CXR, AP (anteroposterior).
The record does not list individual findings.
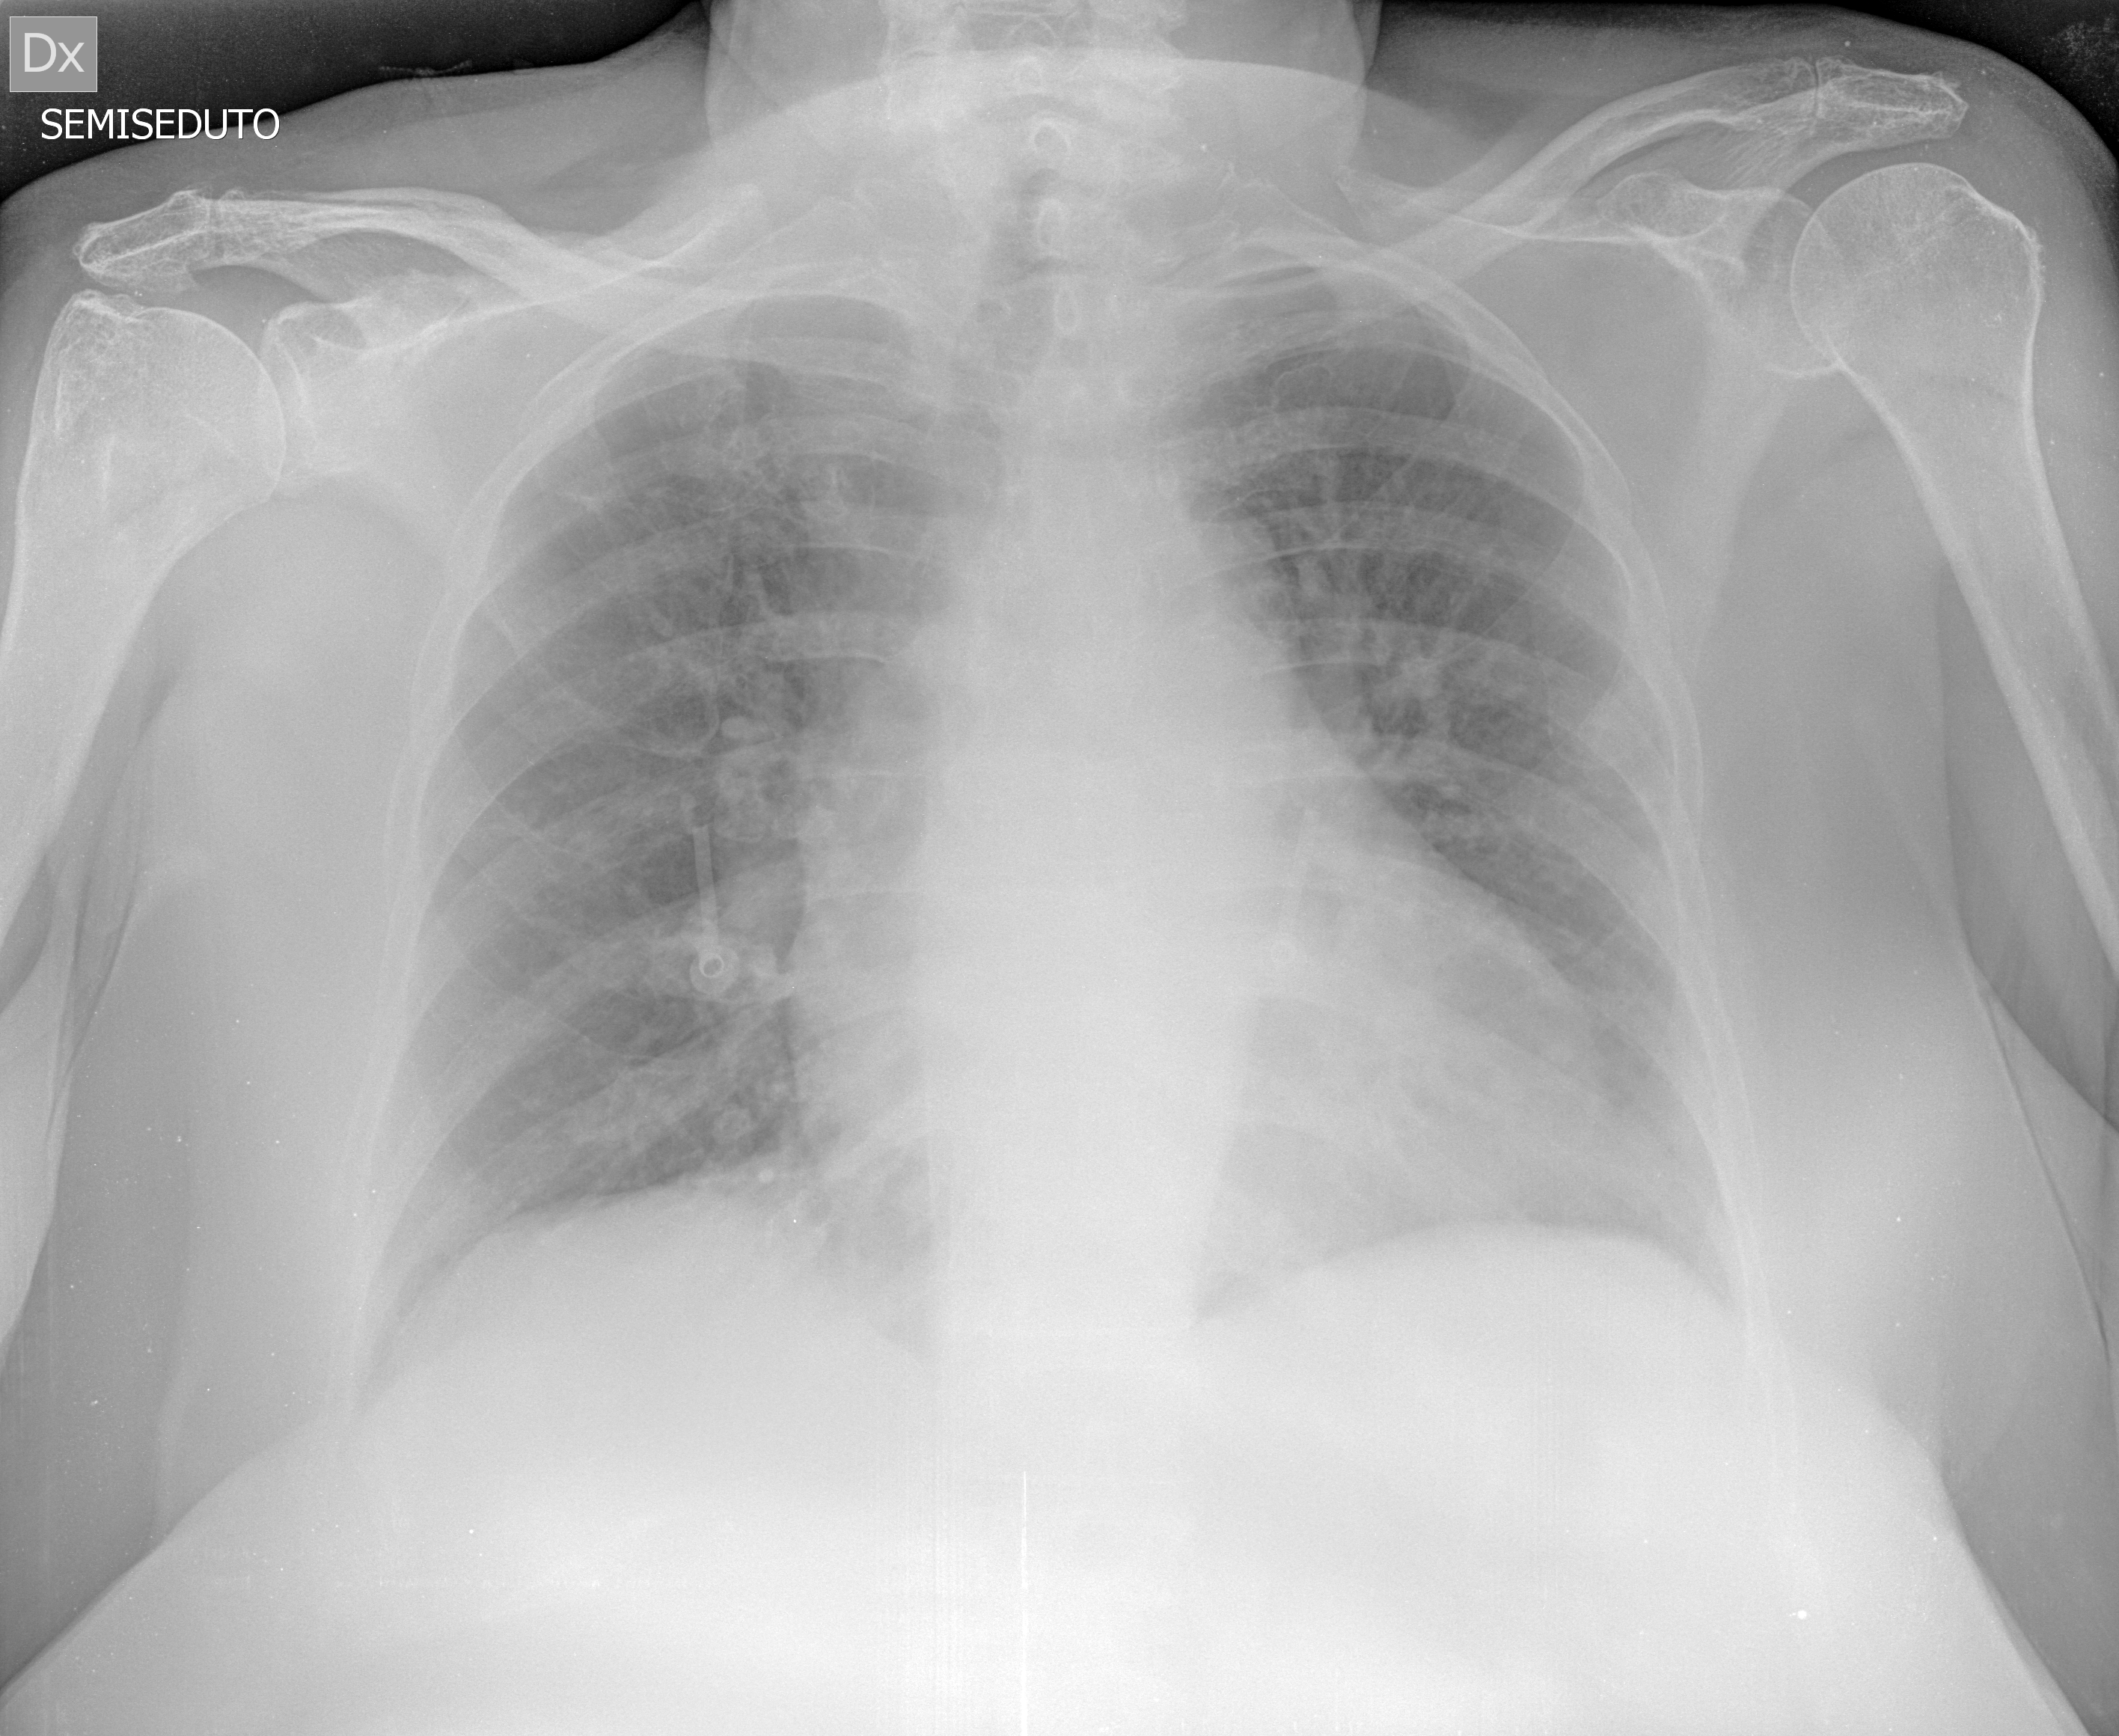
LABORATORY (SARS-CoV-2, nasopharyngeal swab):
Positive (virus detected).